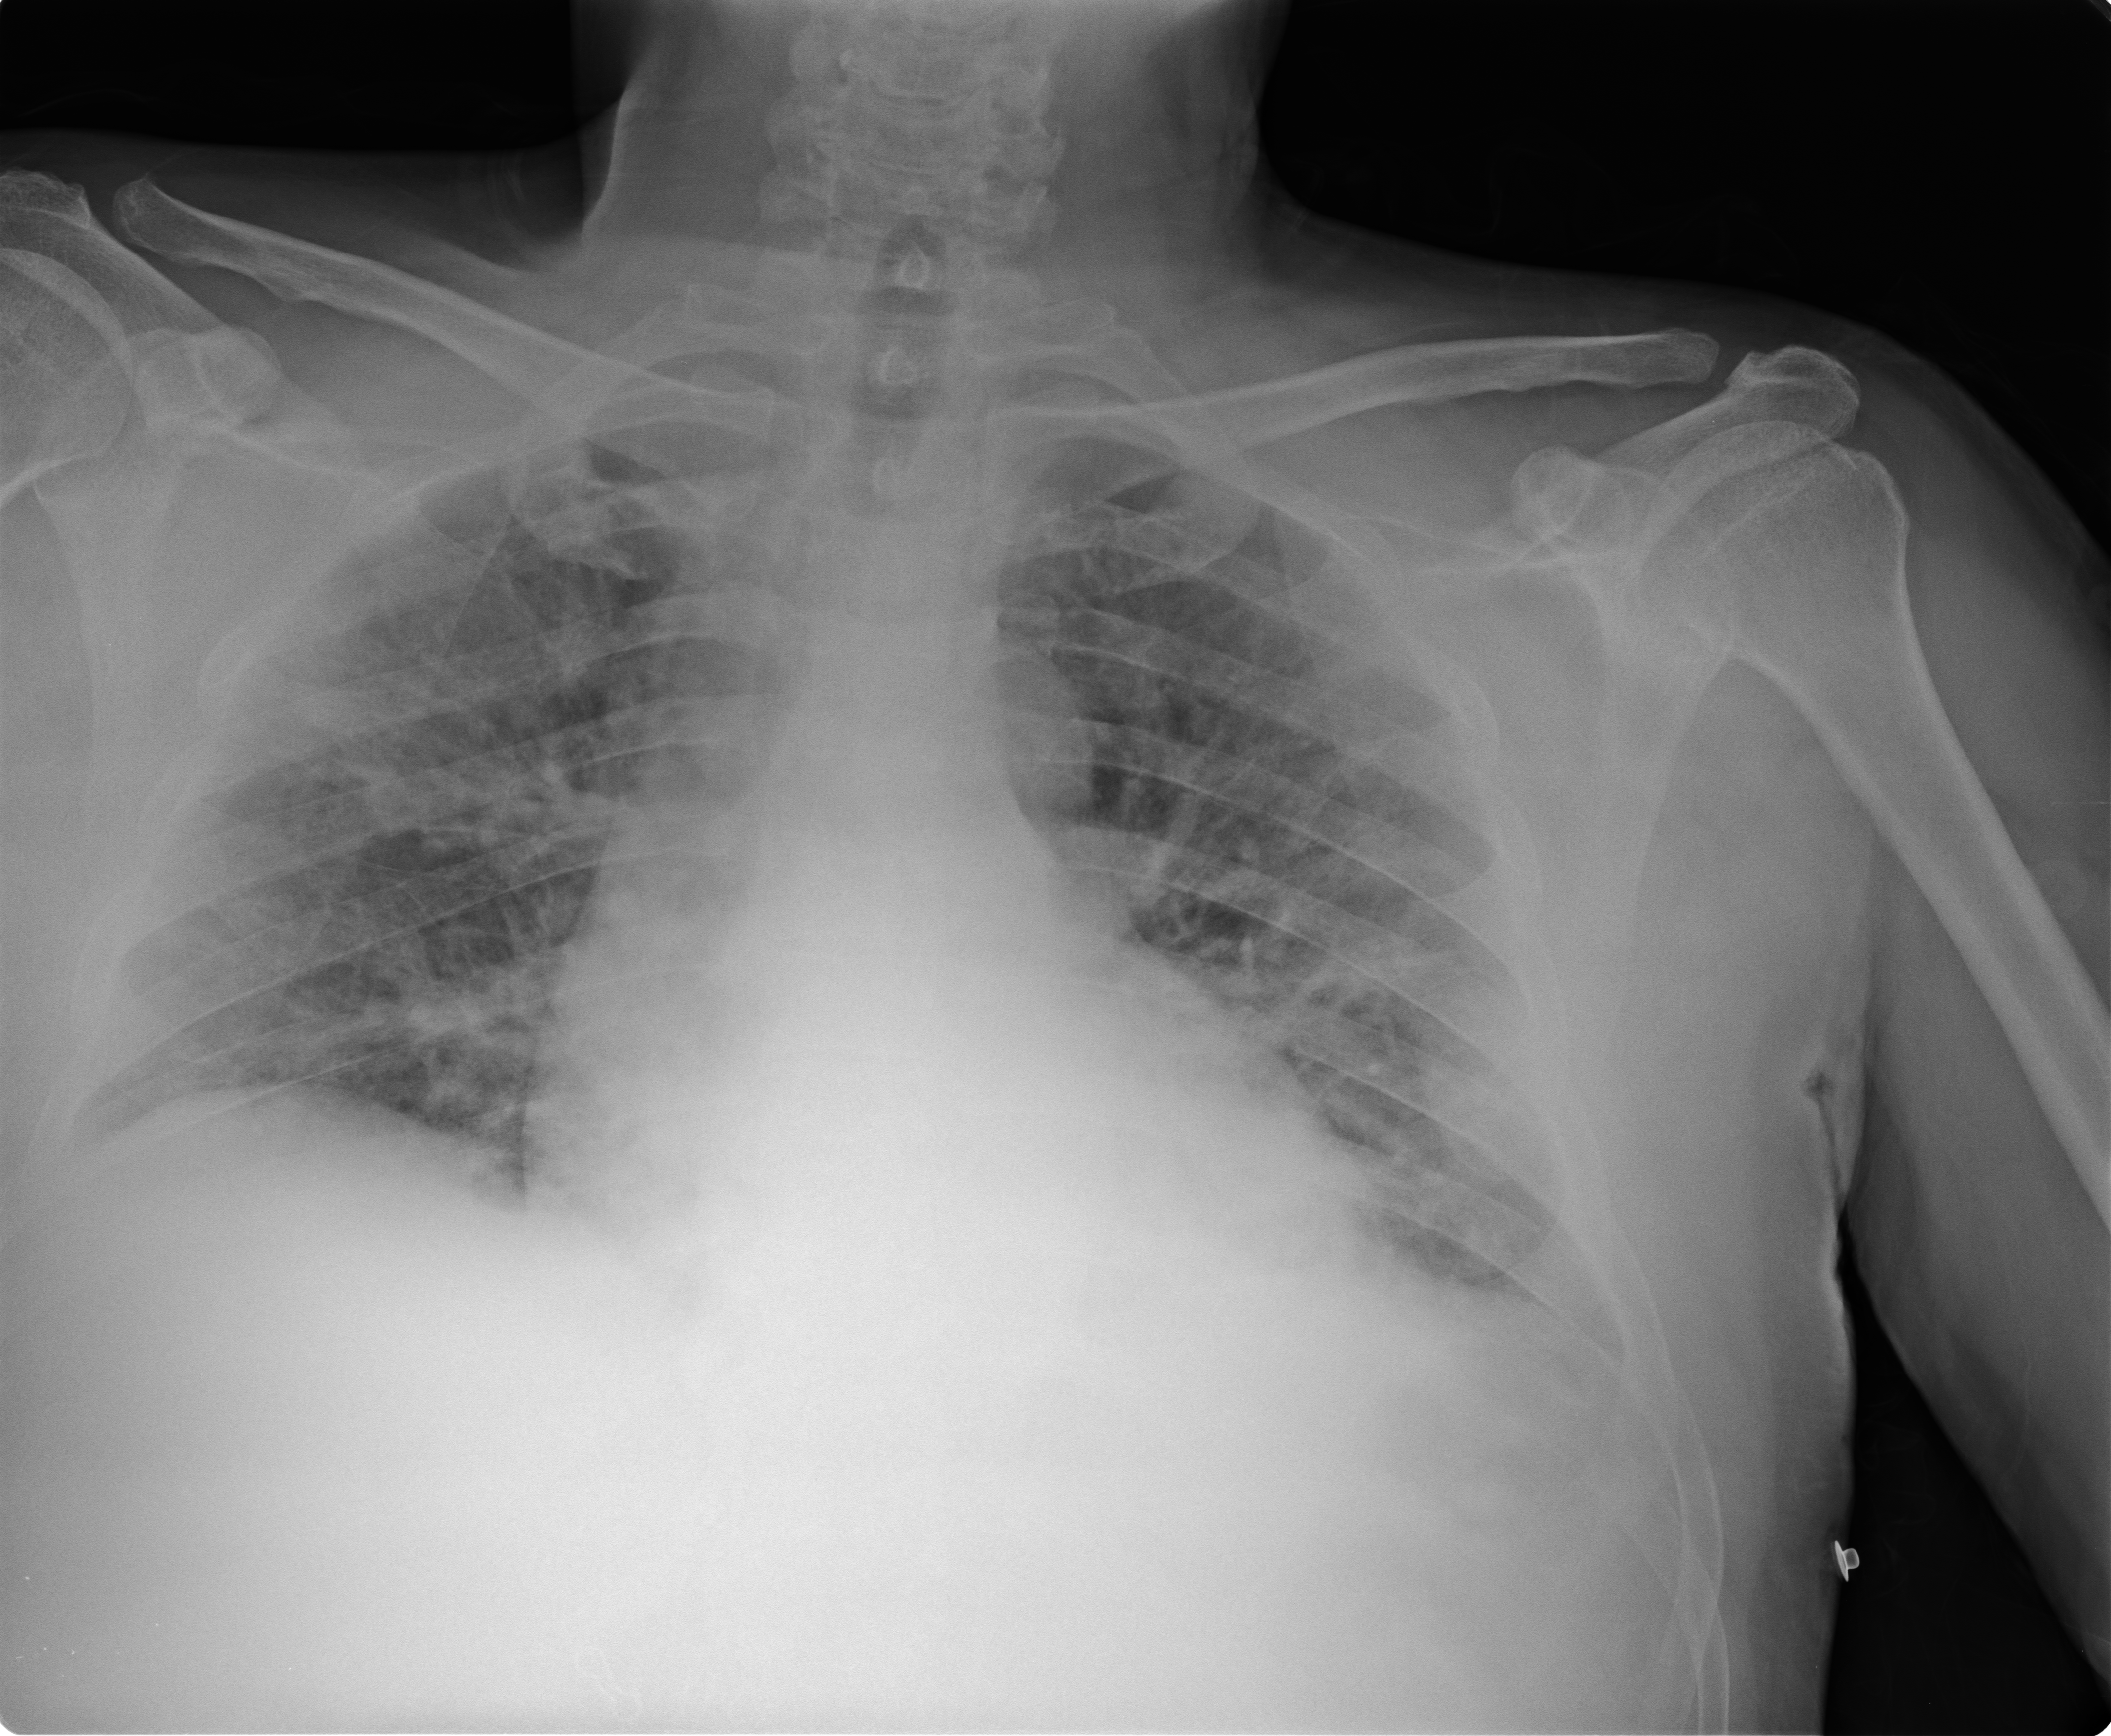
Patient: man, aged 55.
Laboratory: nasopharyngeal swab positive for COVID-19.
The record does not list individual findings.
Chest radiograph.
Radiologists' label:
Abnormal (finding recorded).